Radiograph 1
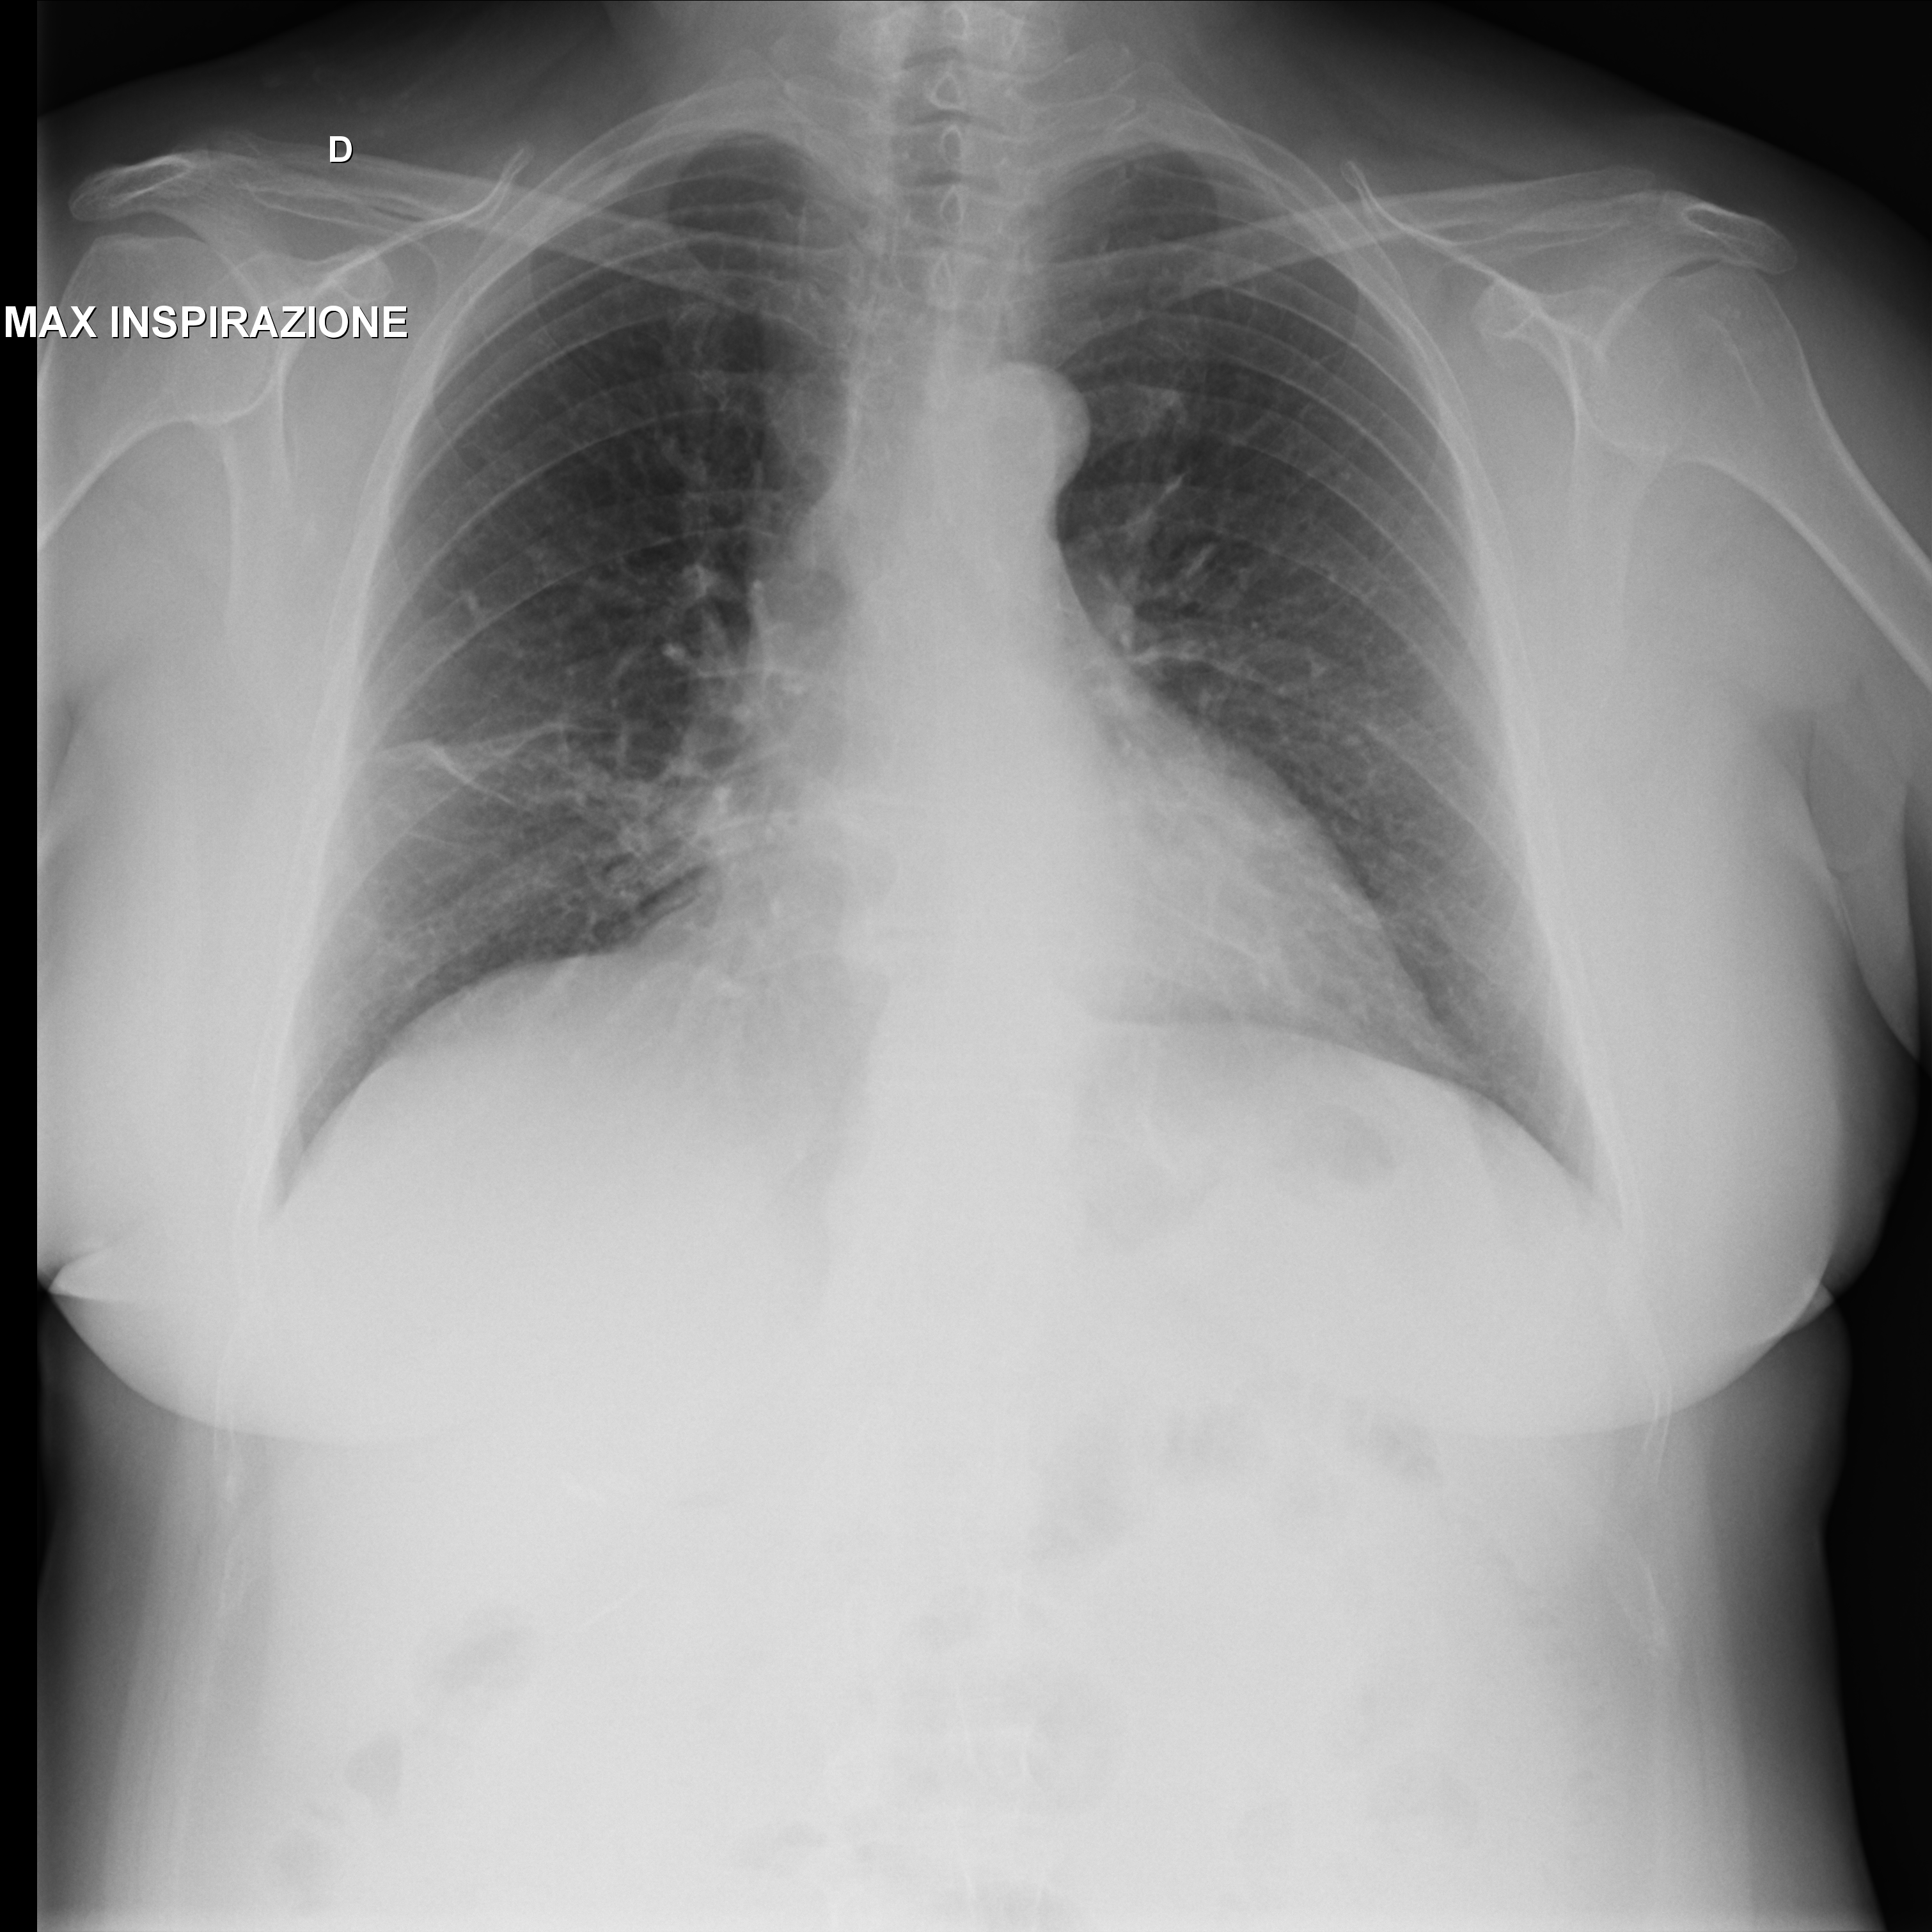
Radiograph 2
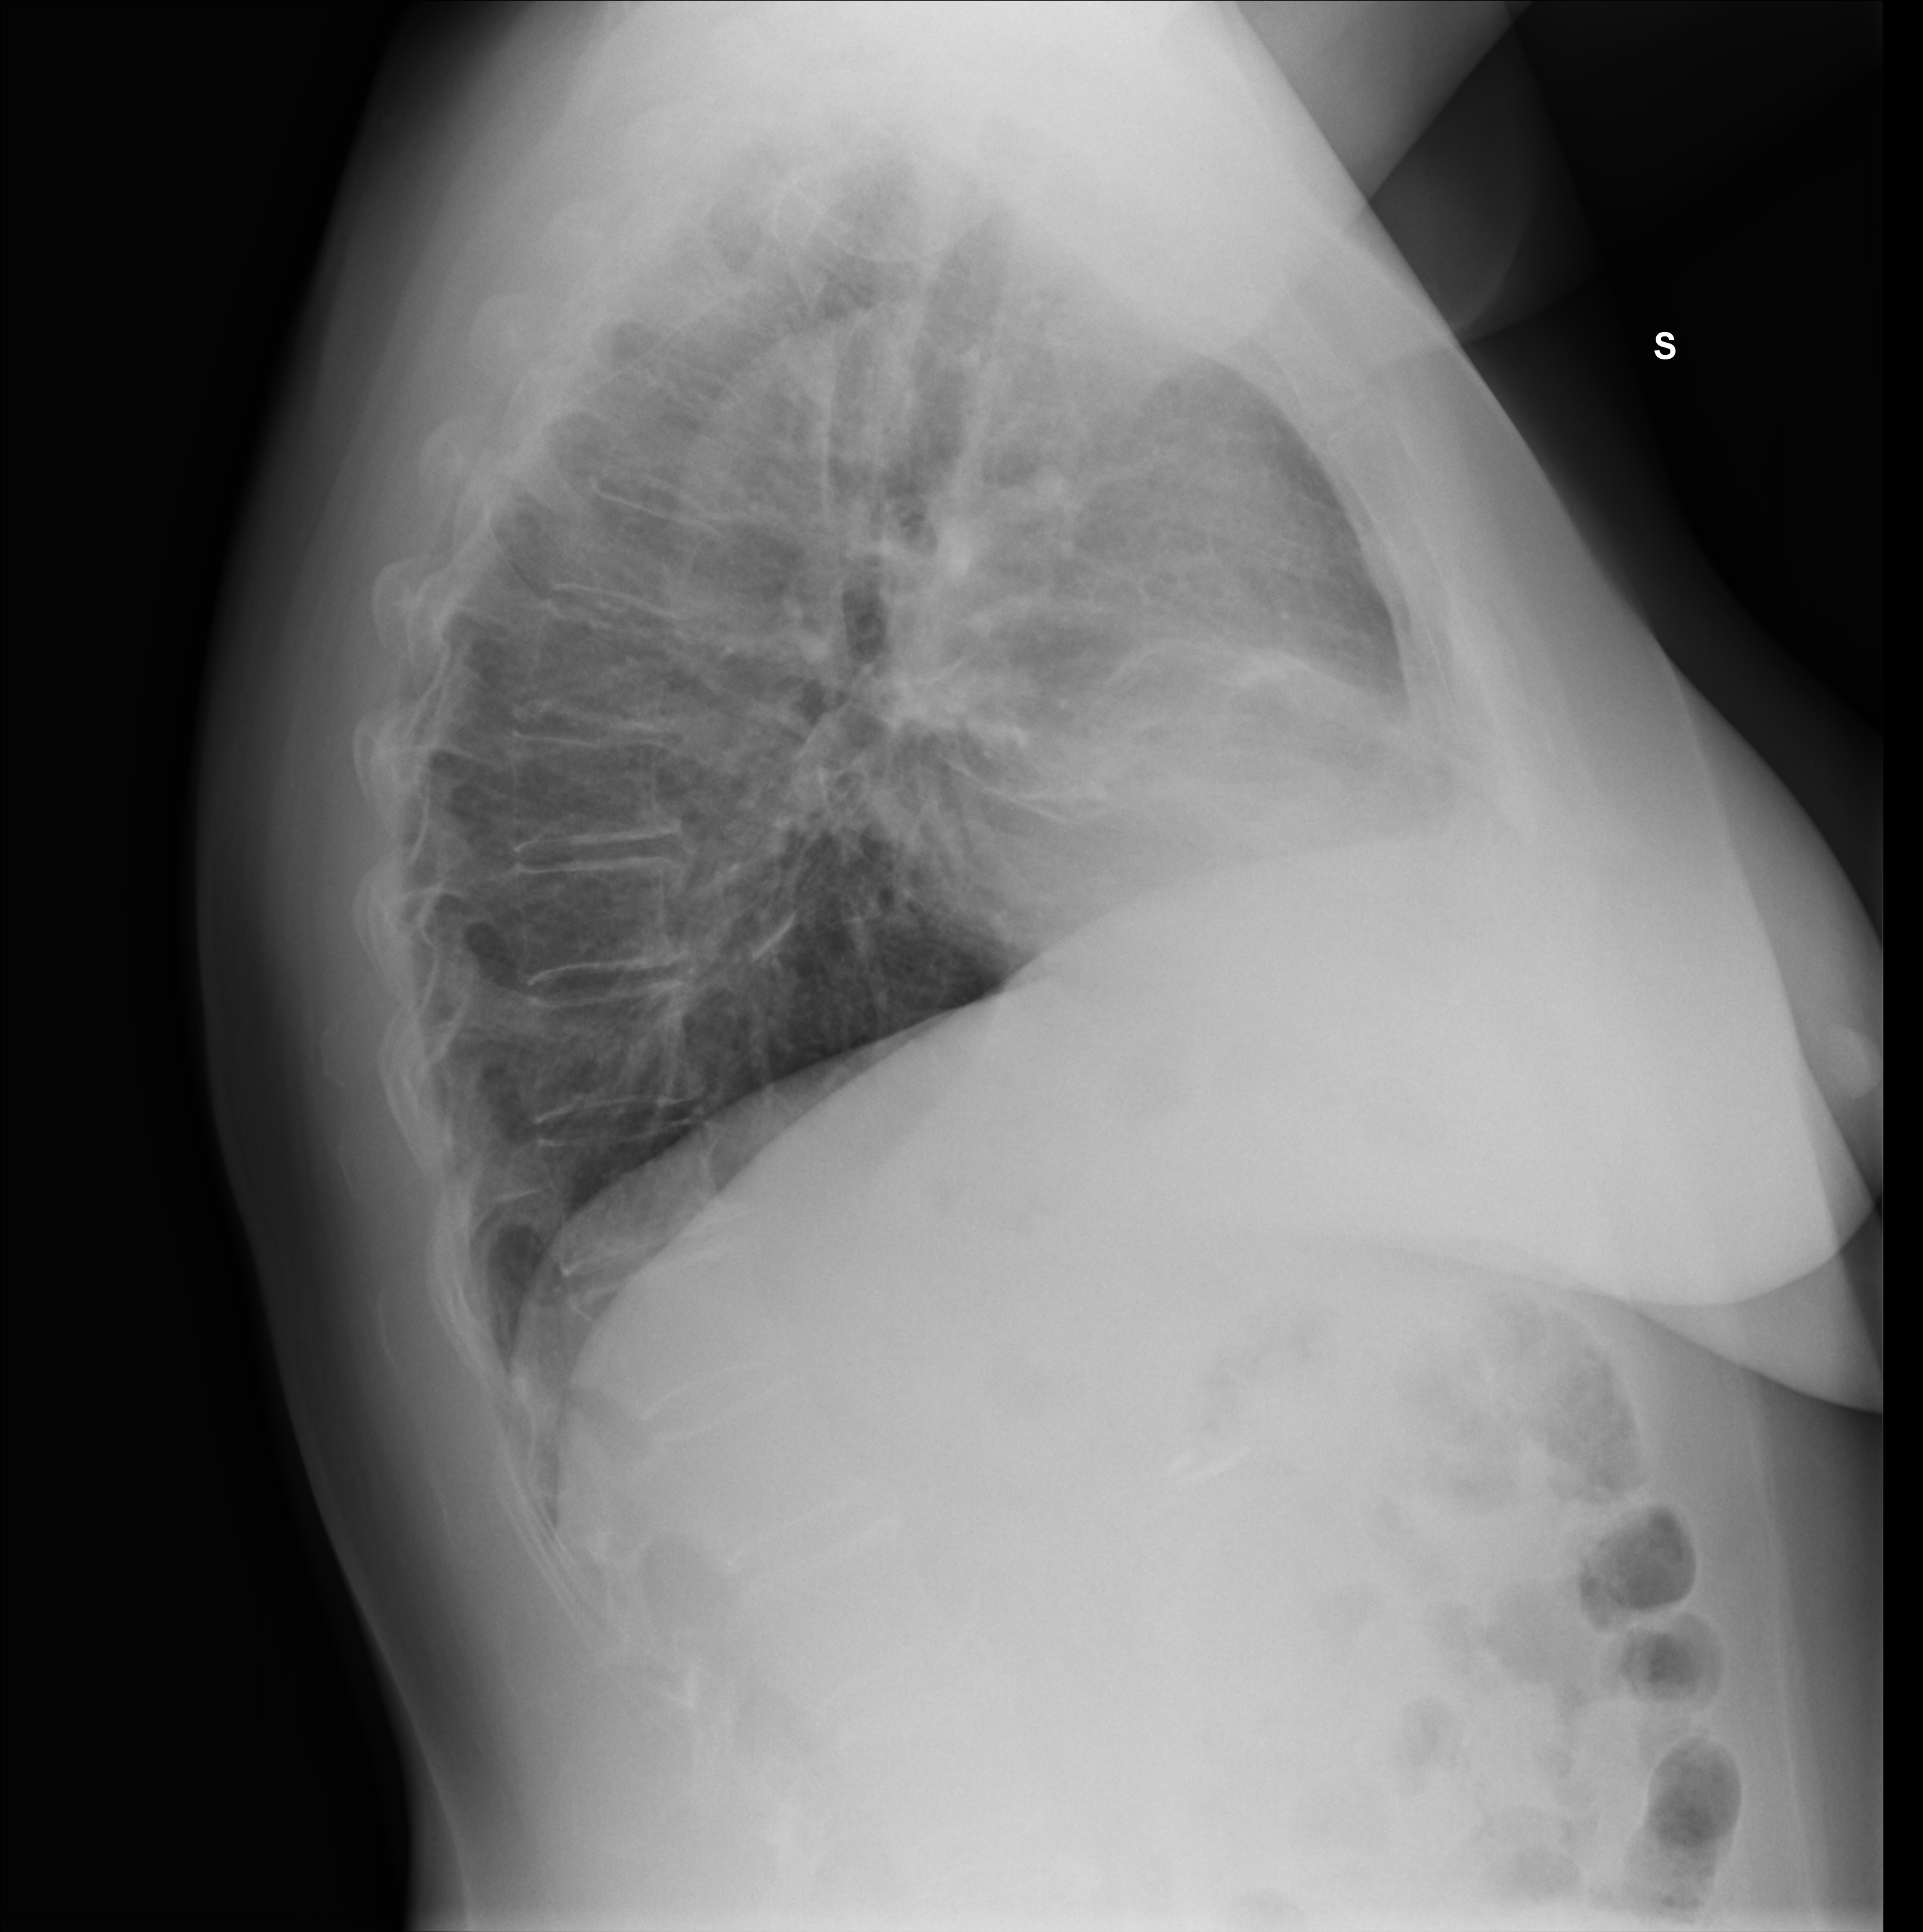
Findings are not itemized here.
Study: chest X-ray
View: PA (Radiograph 1), lateral (Radiograph 2)
SARS-CoV-2 swab result: negative
Finding label: abnormal finding present